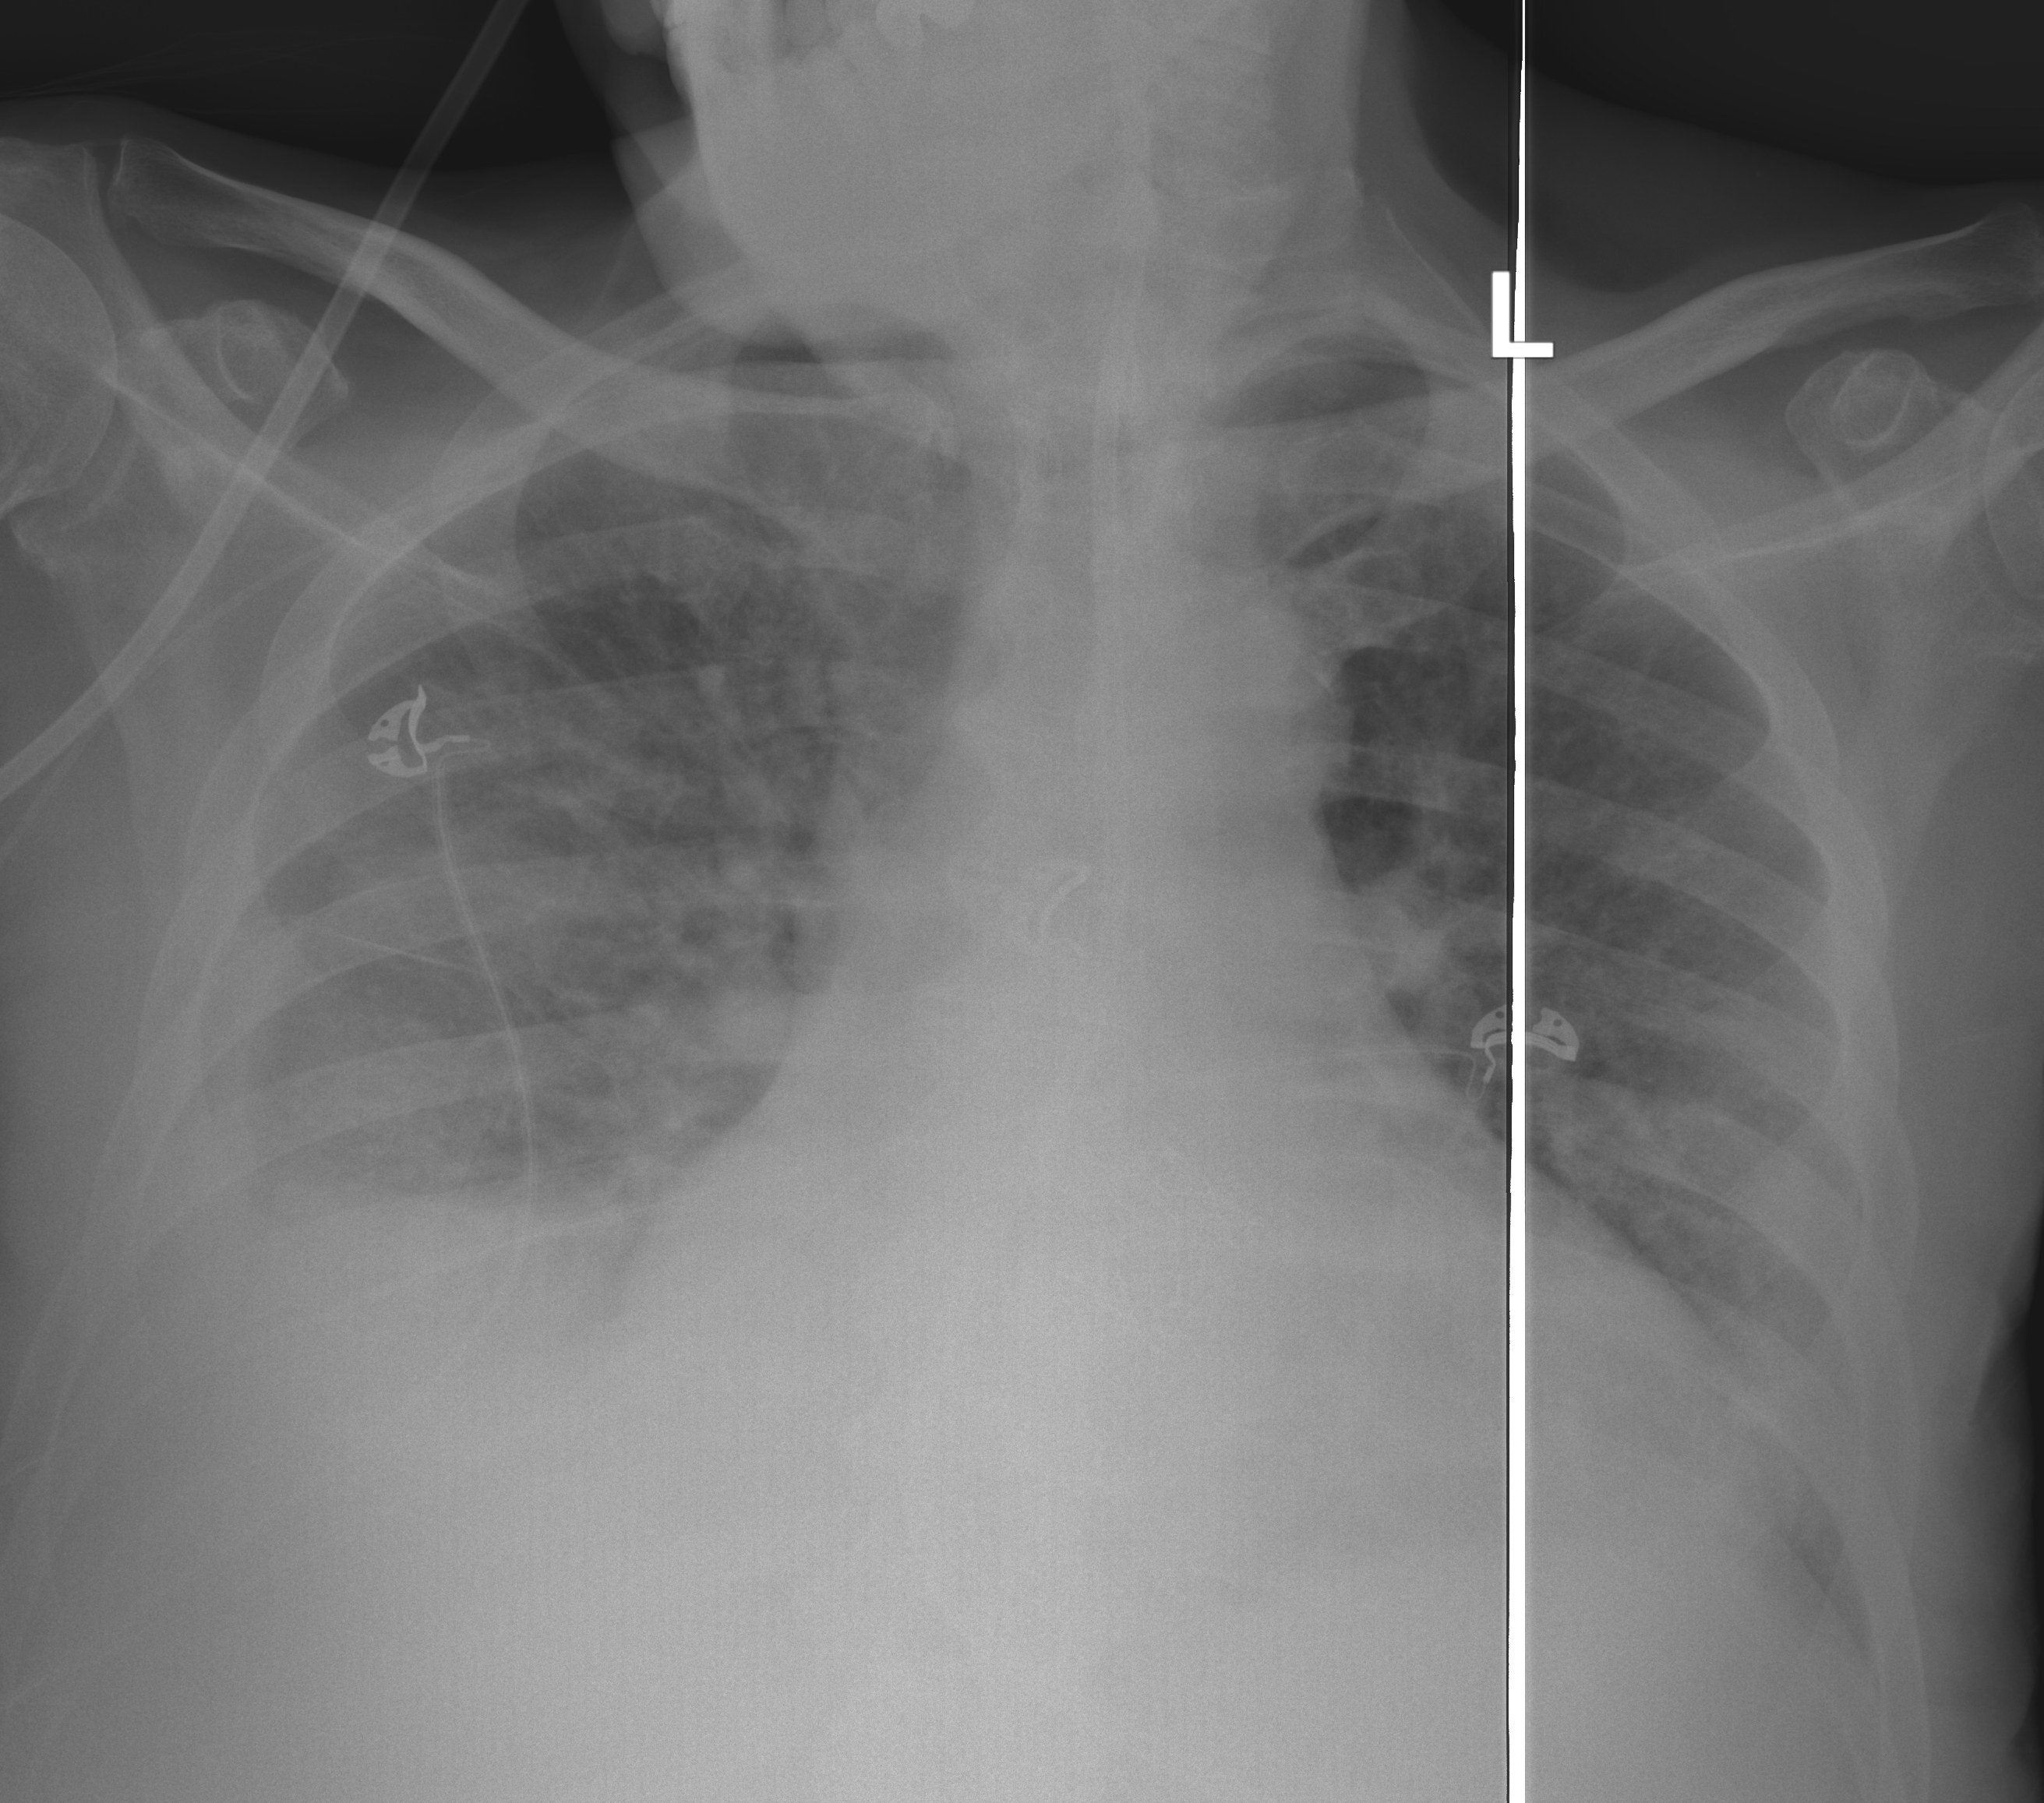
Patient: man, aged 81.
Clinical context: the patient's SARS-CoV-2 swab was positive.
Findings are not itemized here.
Examination: chest radiograph, single anteroposterior (AP) view.
At least one radiological finding was recorded.